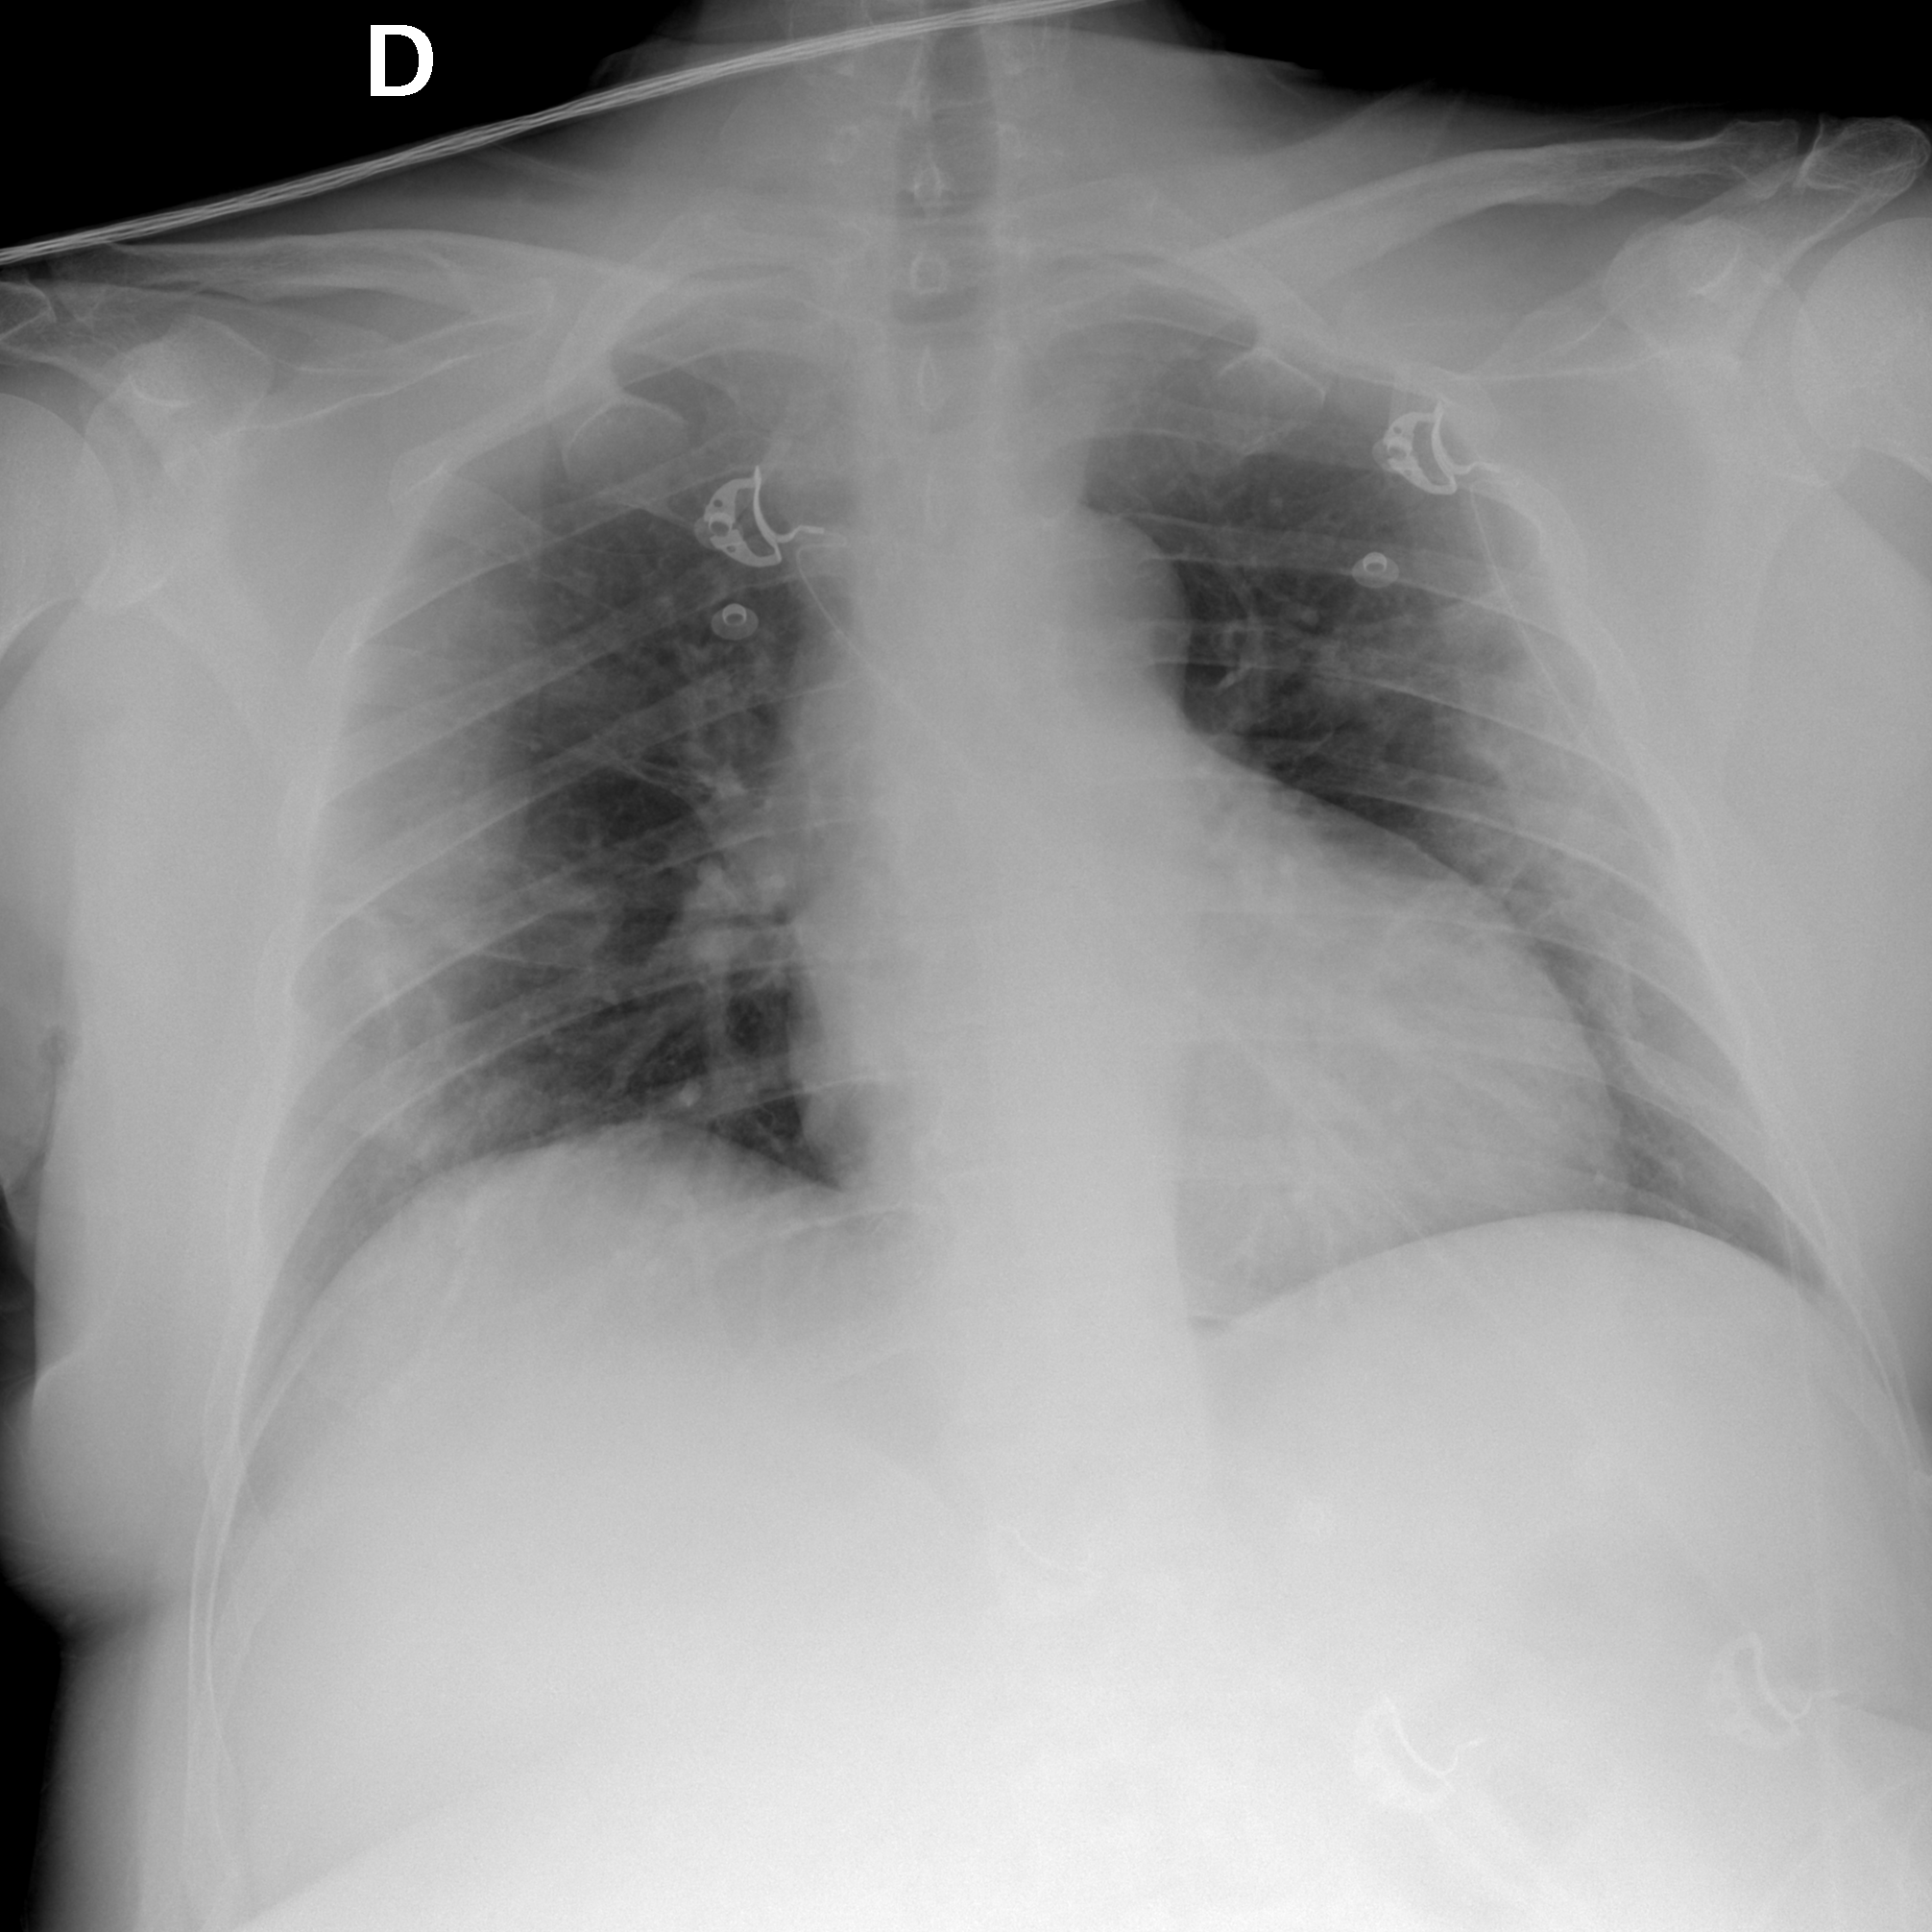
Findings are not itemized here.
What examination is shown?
CXR, anteroposterior (AP).
Laboratory testing of a nasopharyngeal swab was positive for SARS-CoV-2.